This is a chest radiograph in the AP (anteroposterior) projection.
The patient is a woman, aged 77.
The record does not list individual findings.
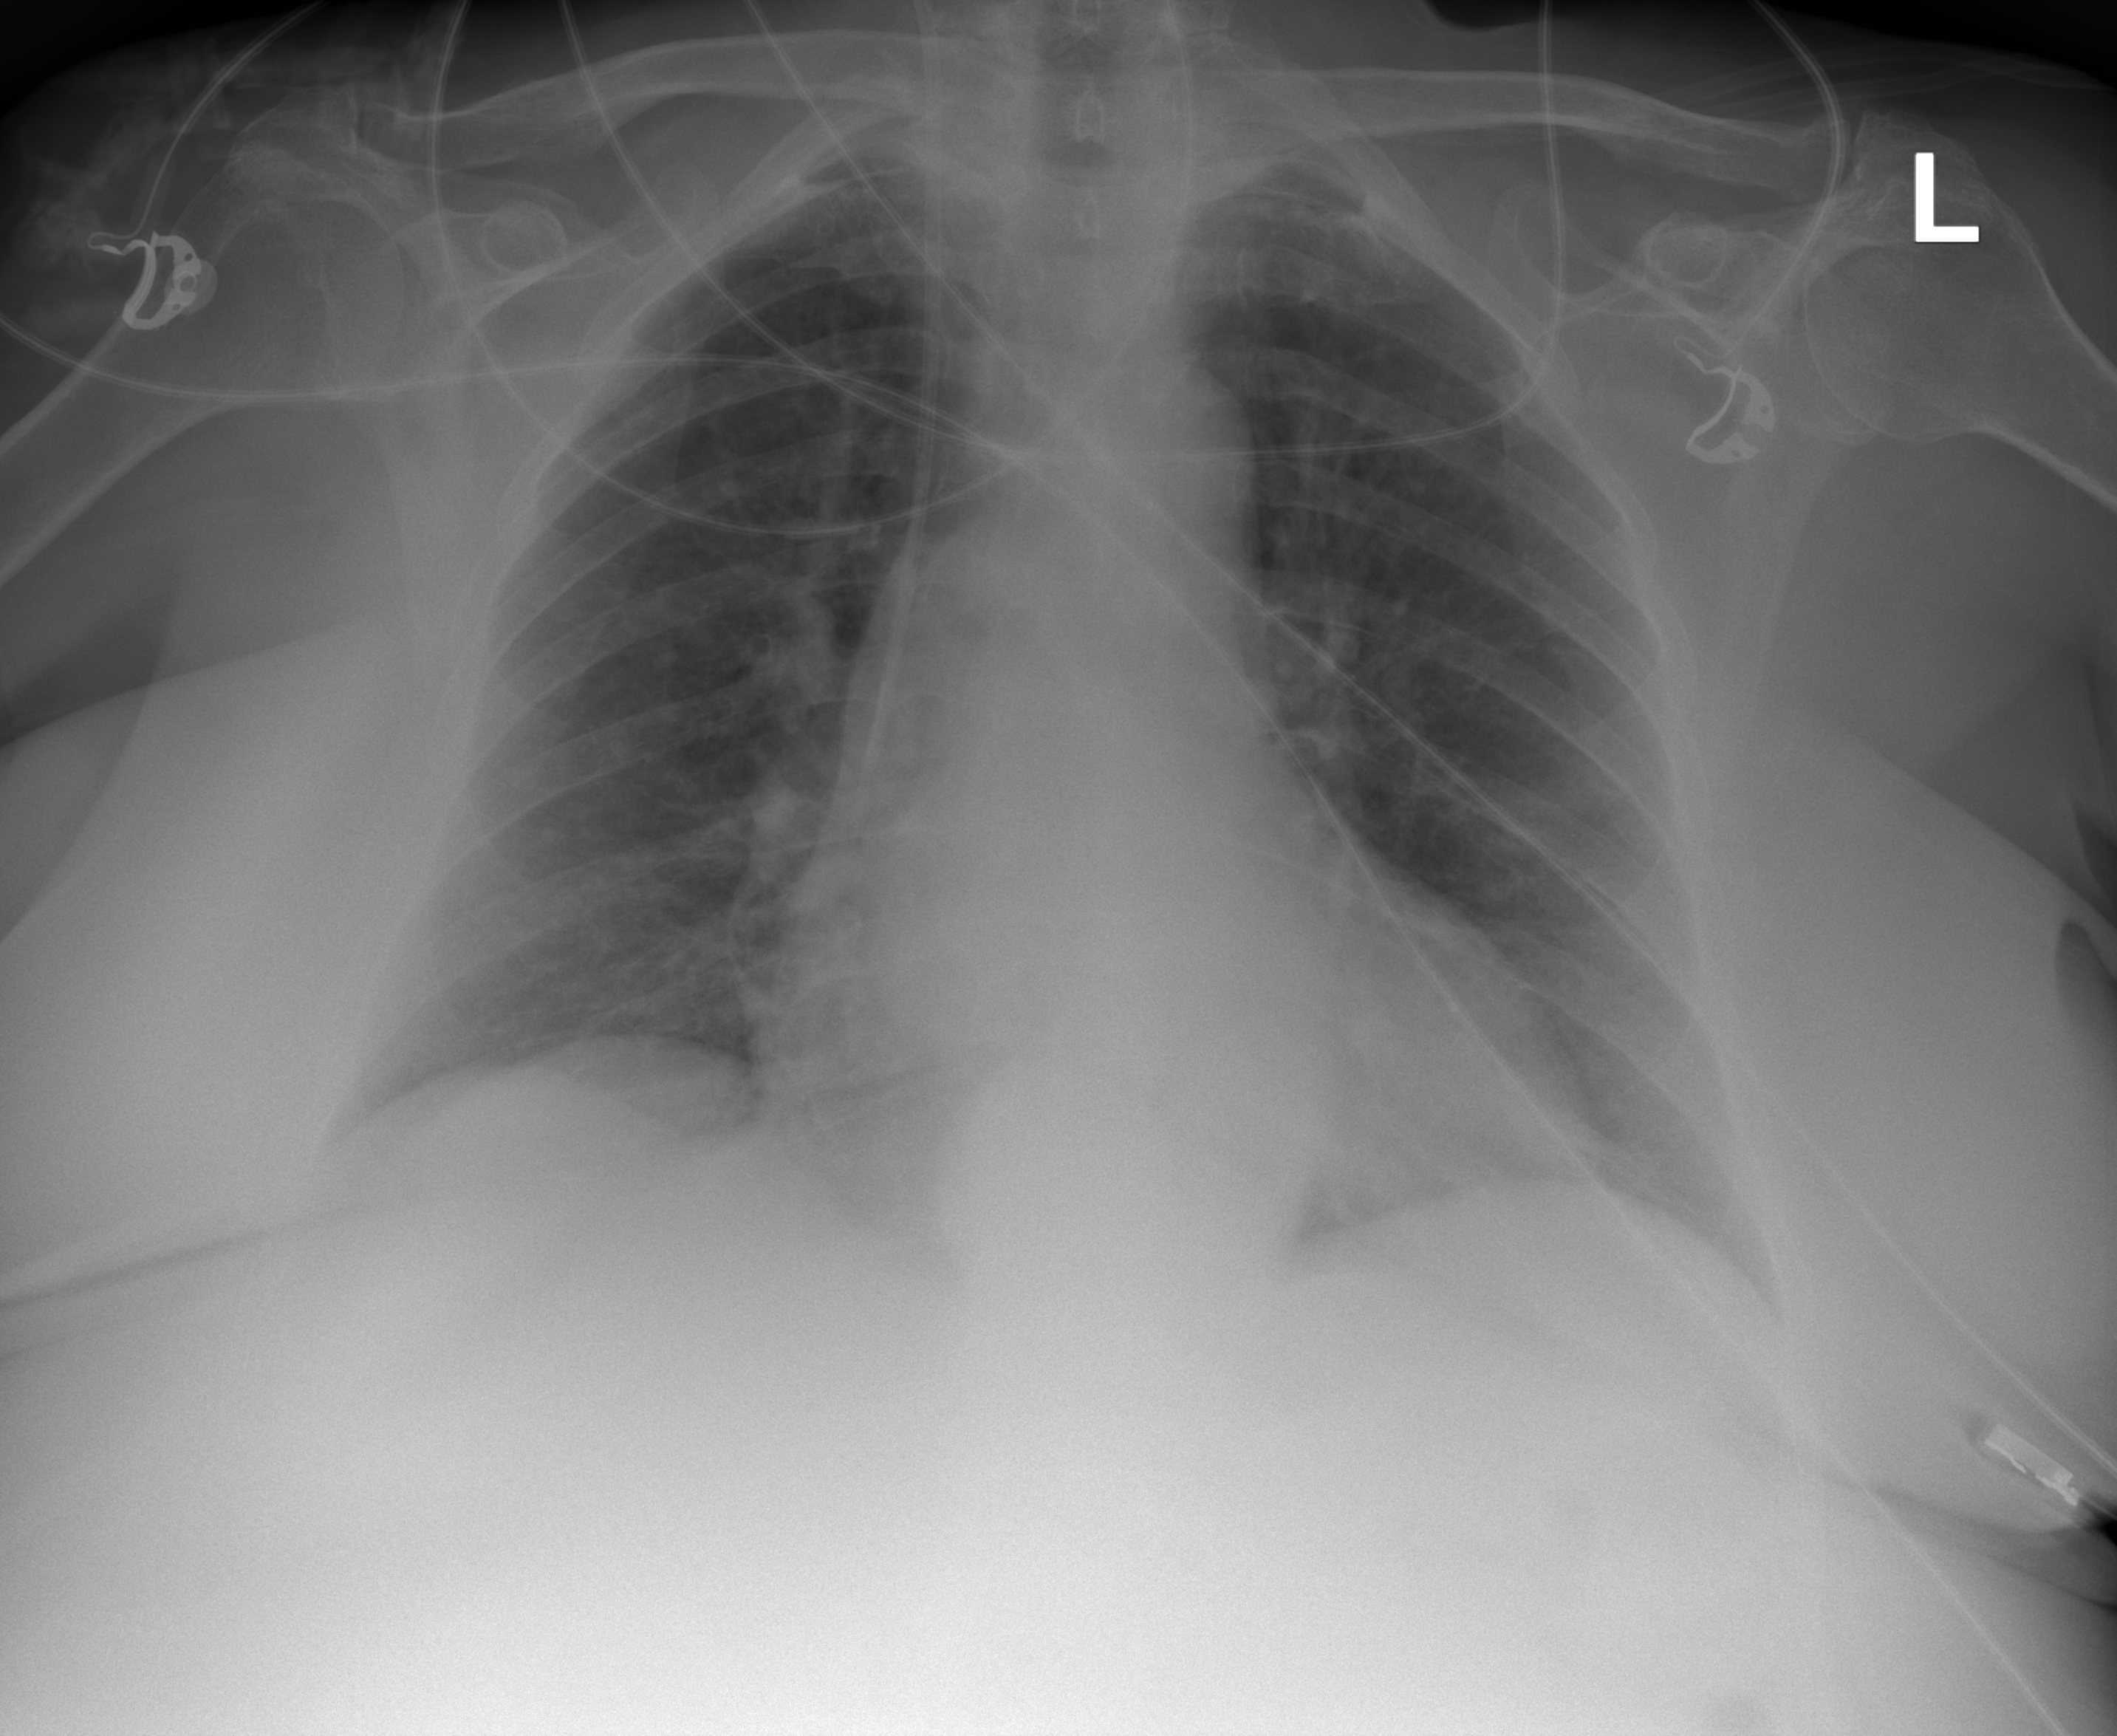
COVID-19 swab result:
Positive (virus detected).
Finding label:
No apparent lung pathology.